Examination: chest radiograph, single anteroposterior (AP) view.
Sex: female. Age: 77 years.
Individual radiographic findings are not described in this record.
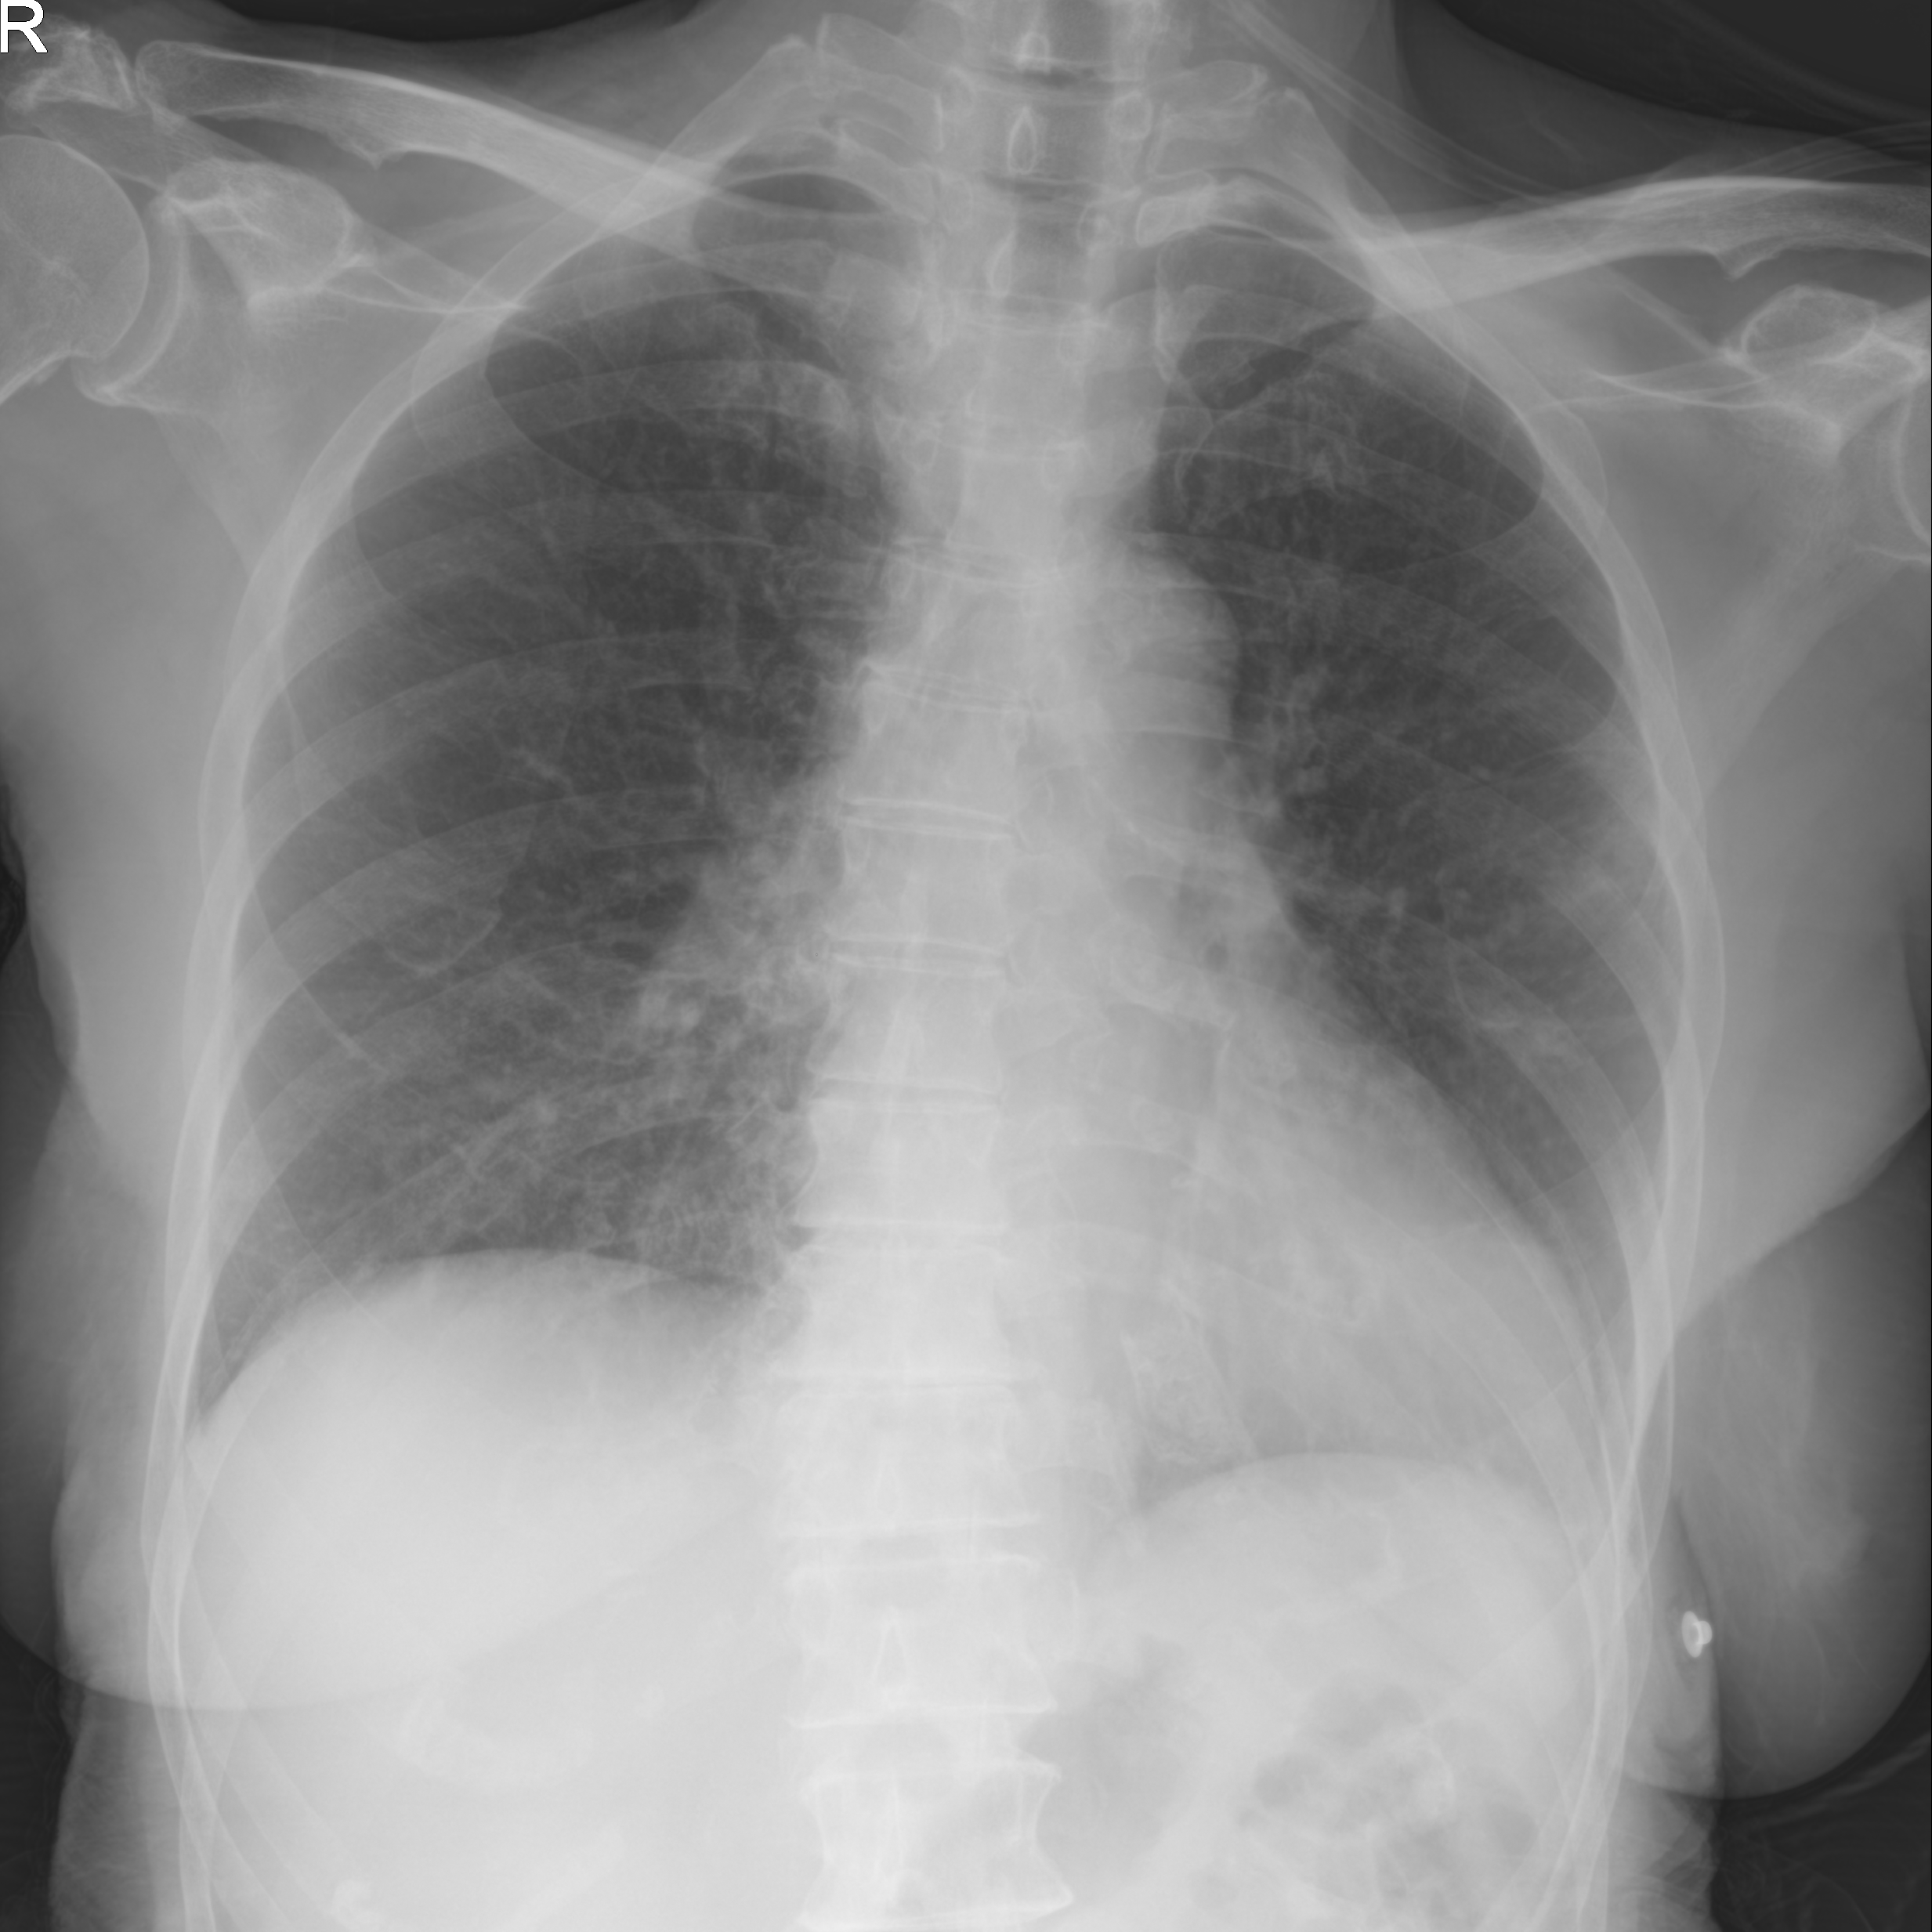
SARS-CoV-2 swab:
Positive (virus detected).